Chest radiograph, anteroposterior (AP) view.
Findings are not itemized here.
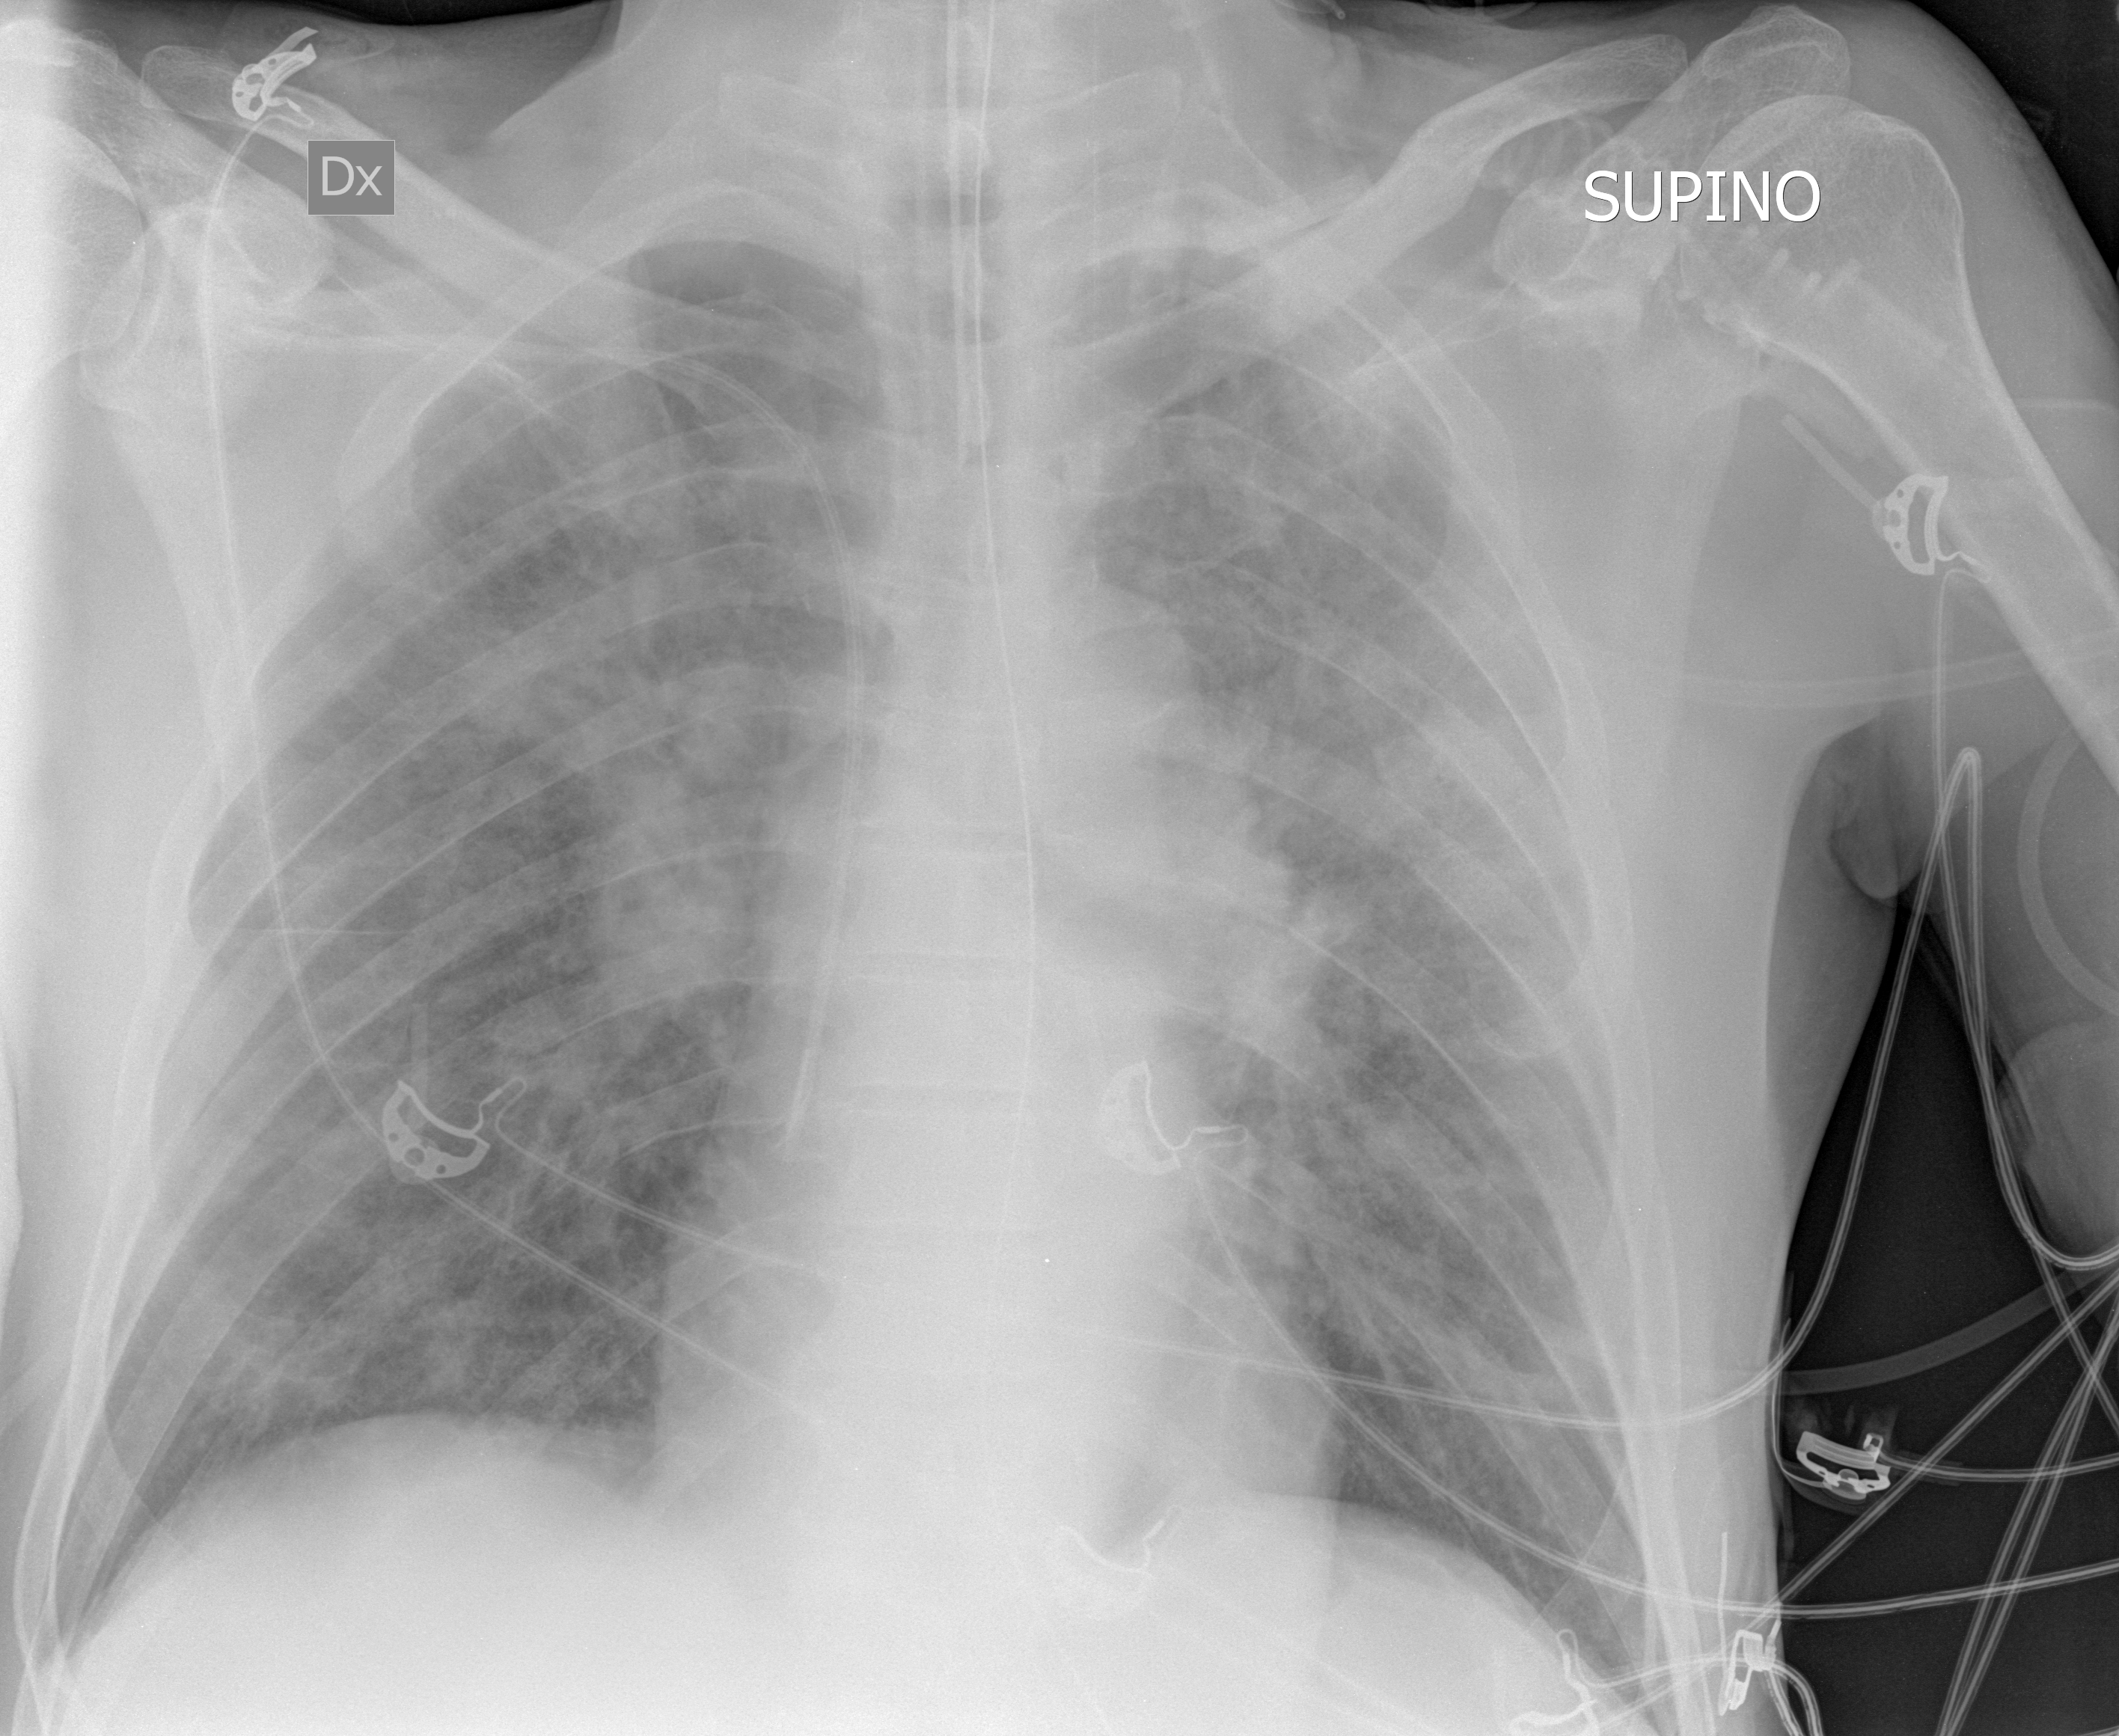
The patient's COVID-19 swab test came back positive.